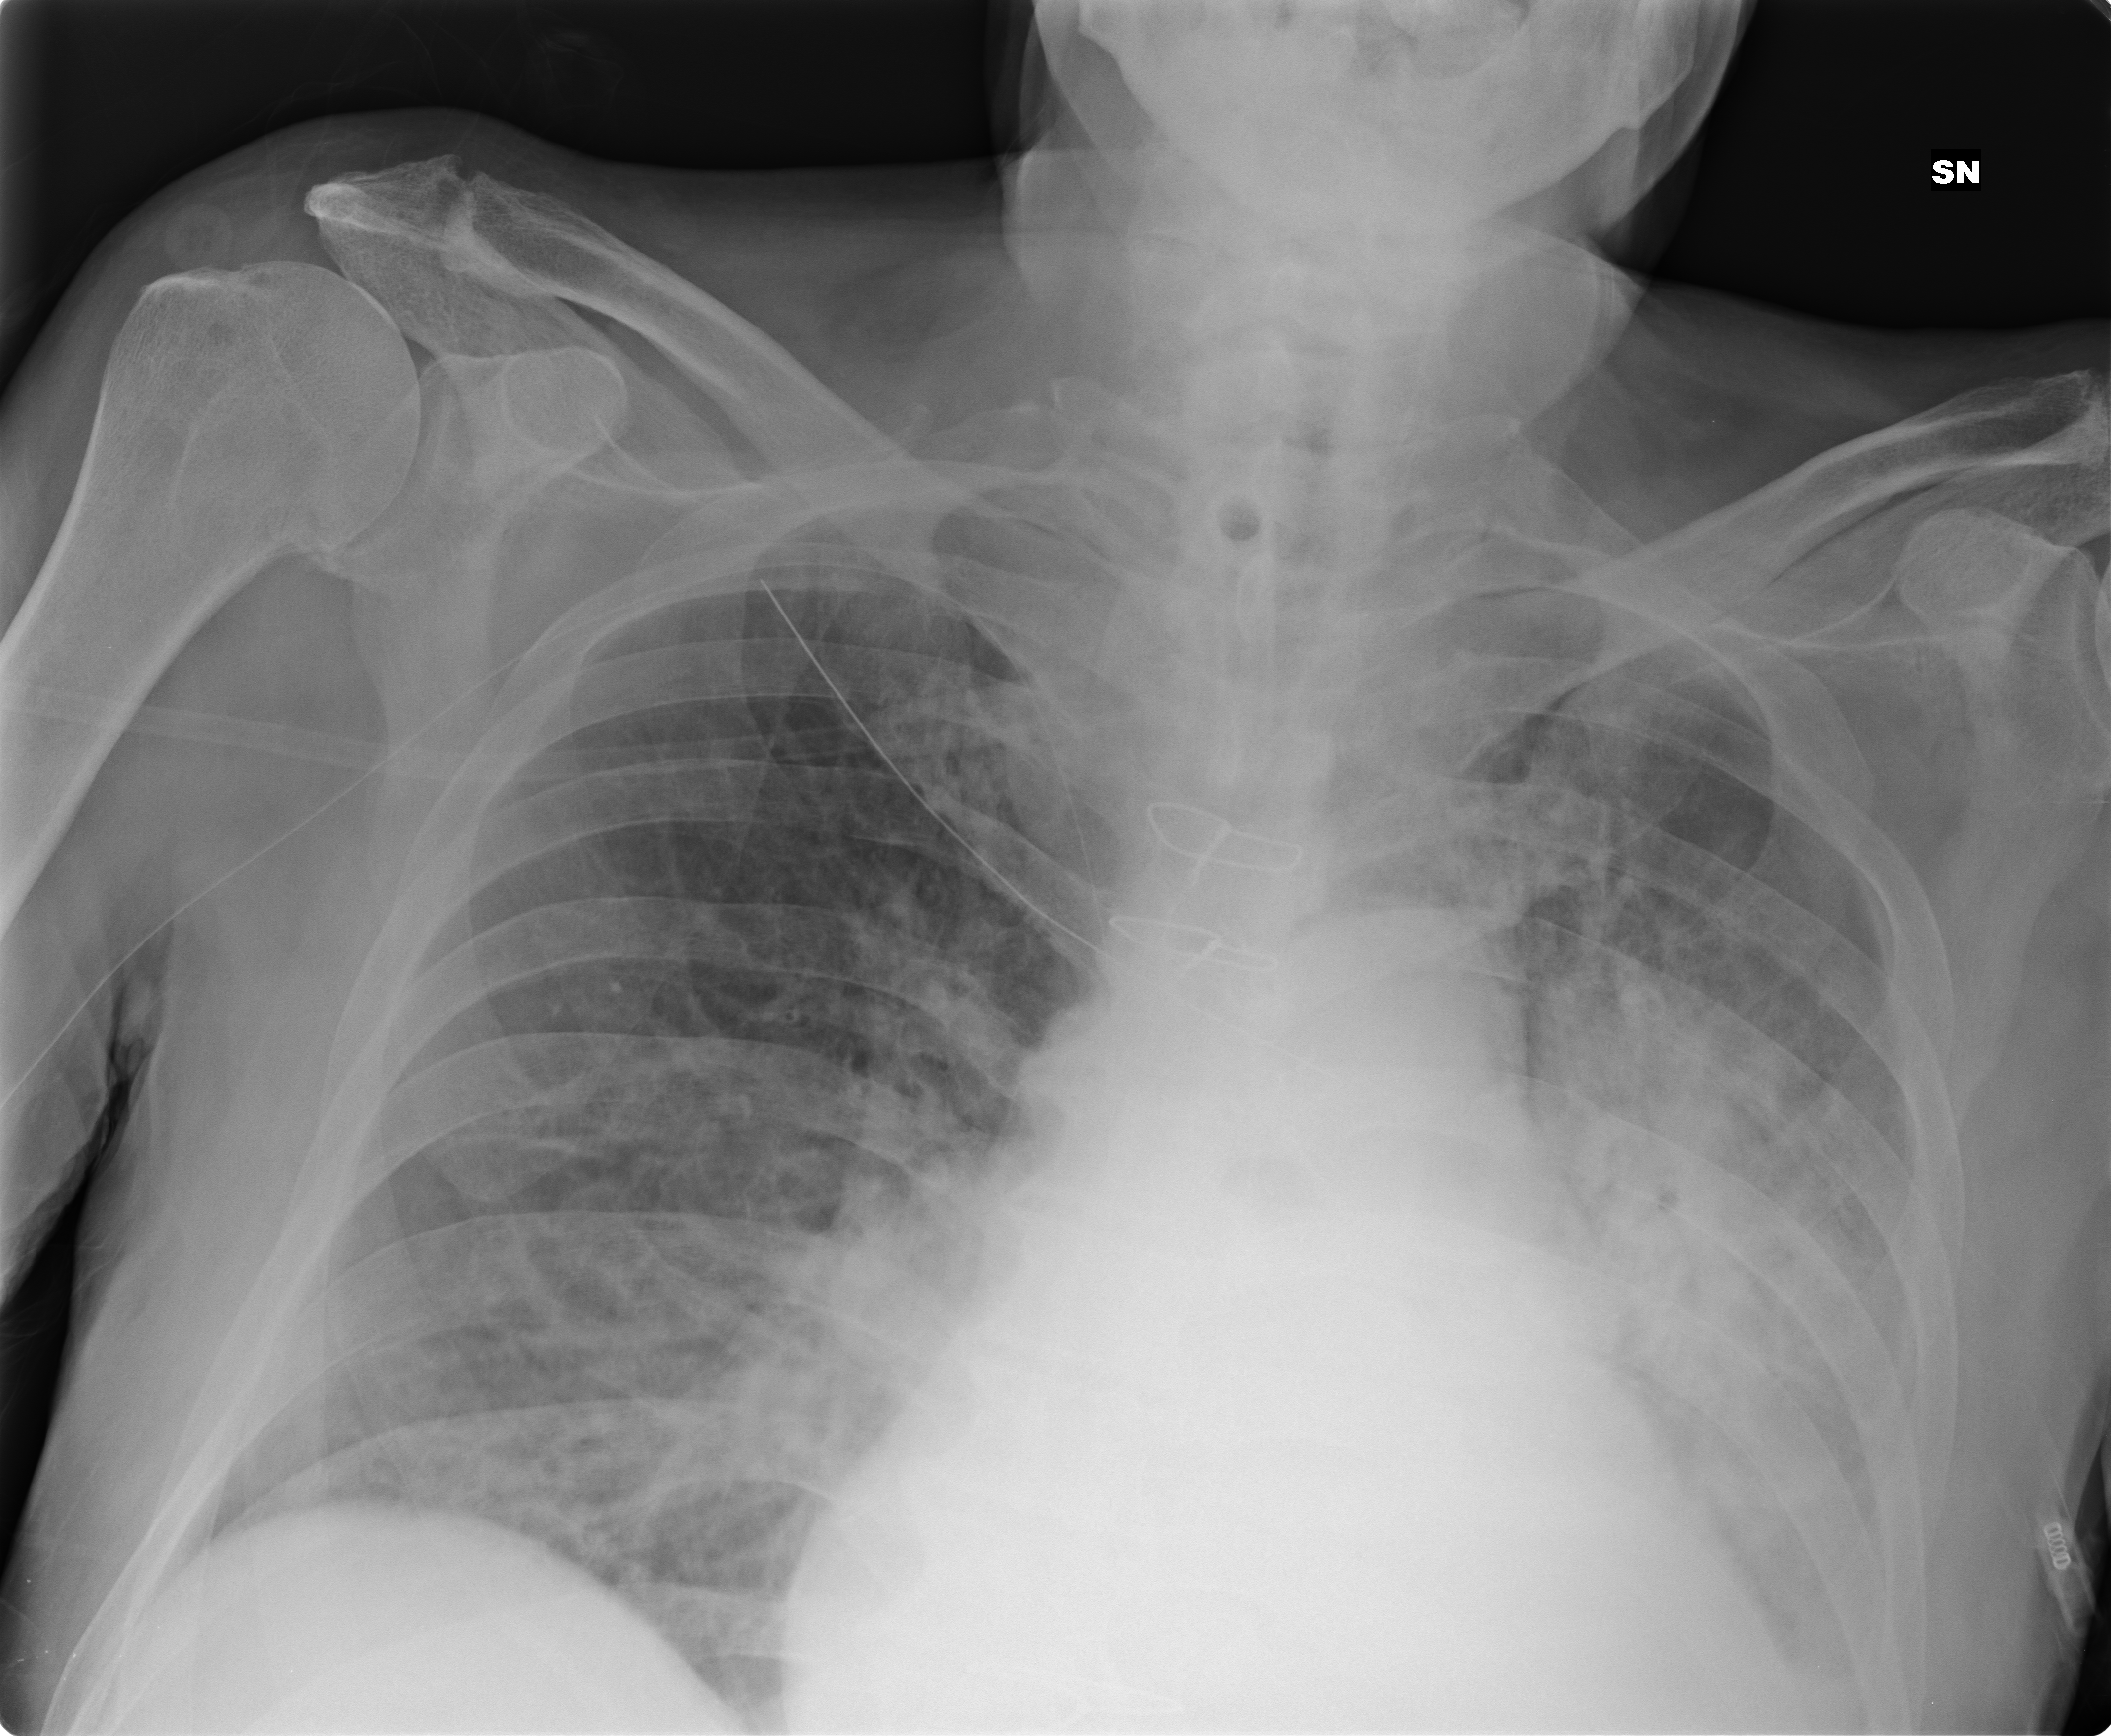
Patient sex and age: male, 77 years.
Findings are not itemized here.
Chest radiograph.
The patient tested positive for COVID-19 on a nasopharyngeal swab.
Radiologists recorded an abnormal finding.